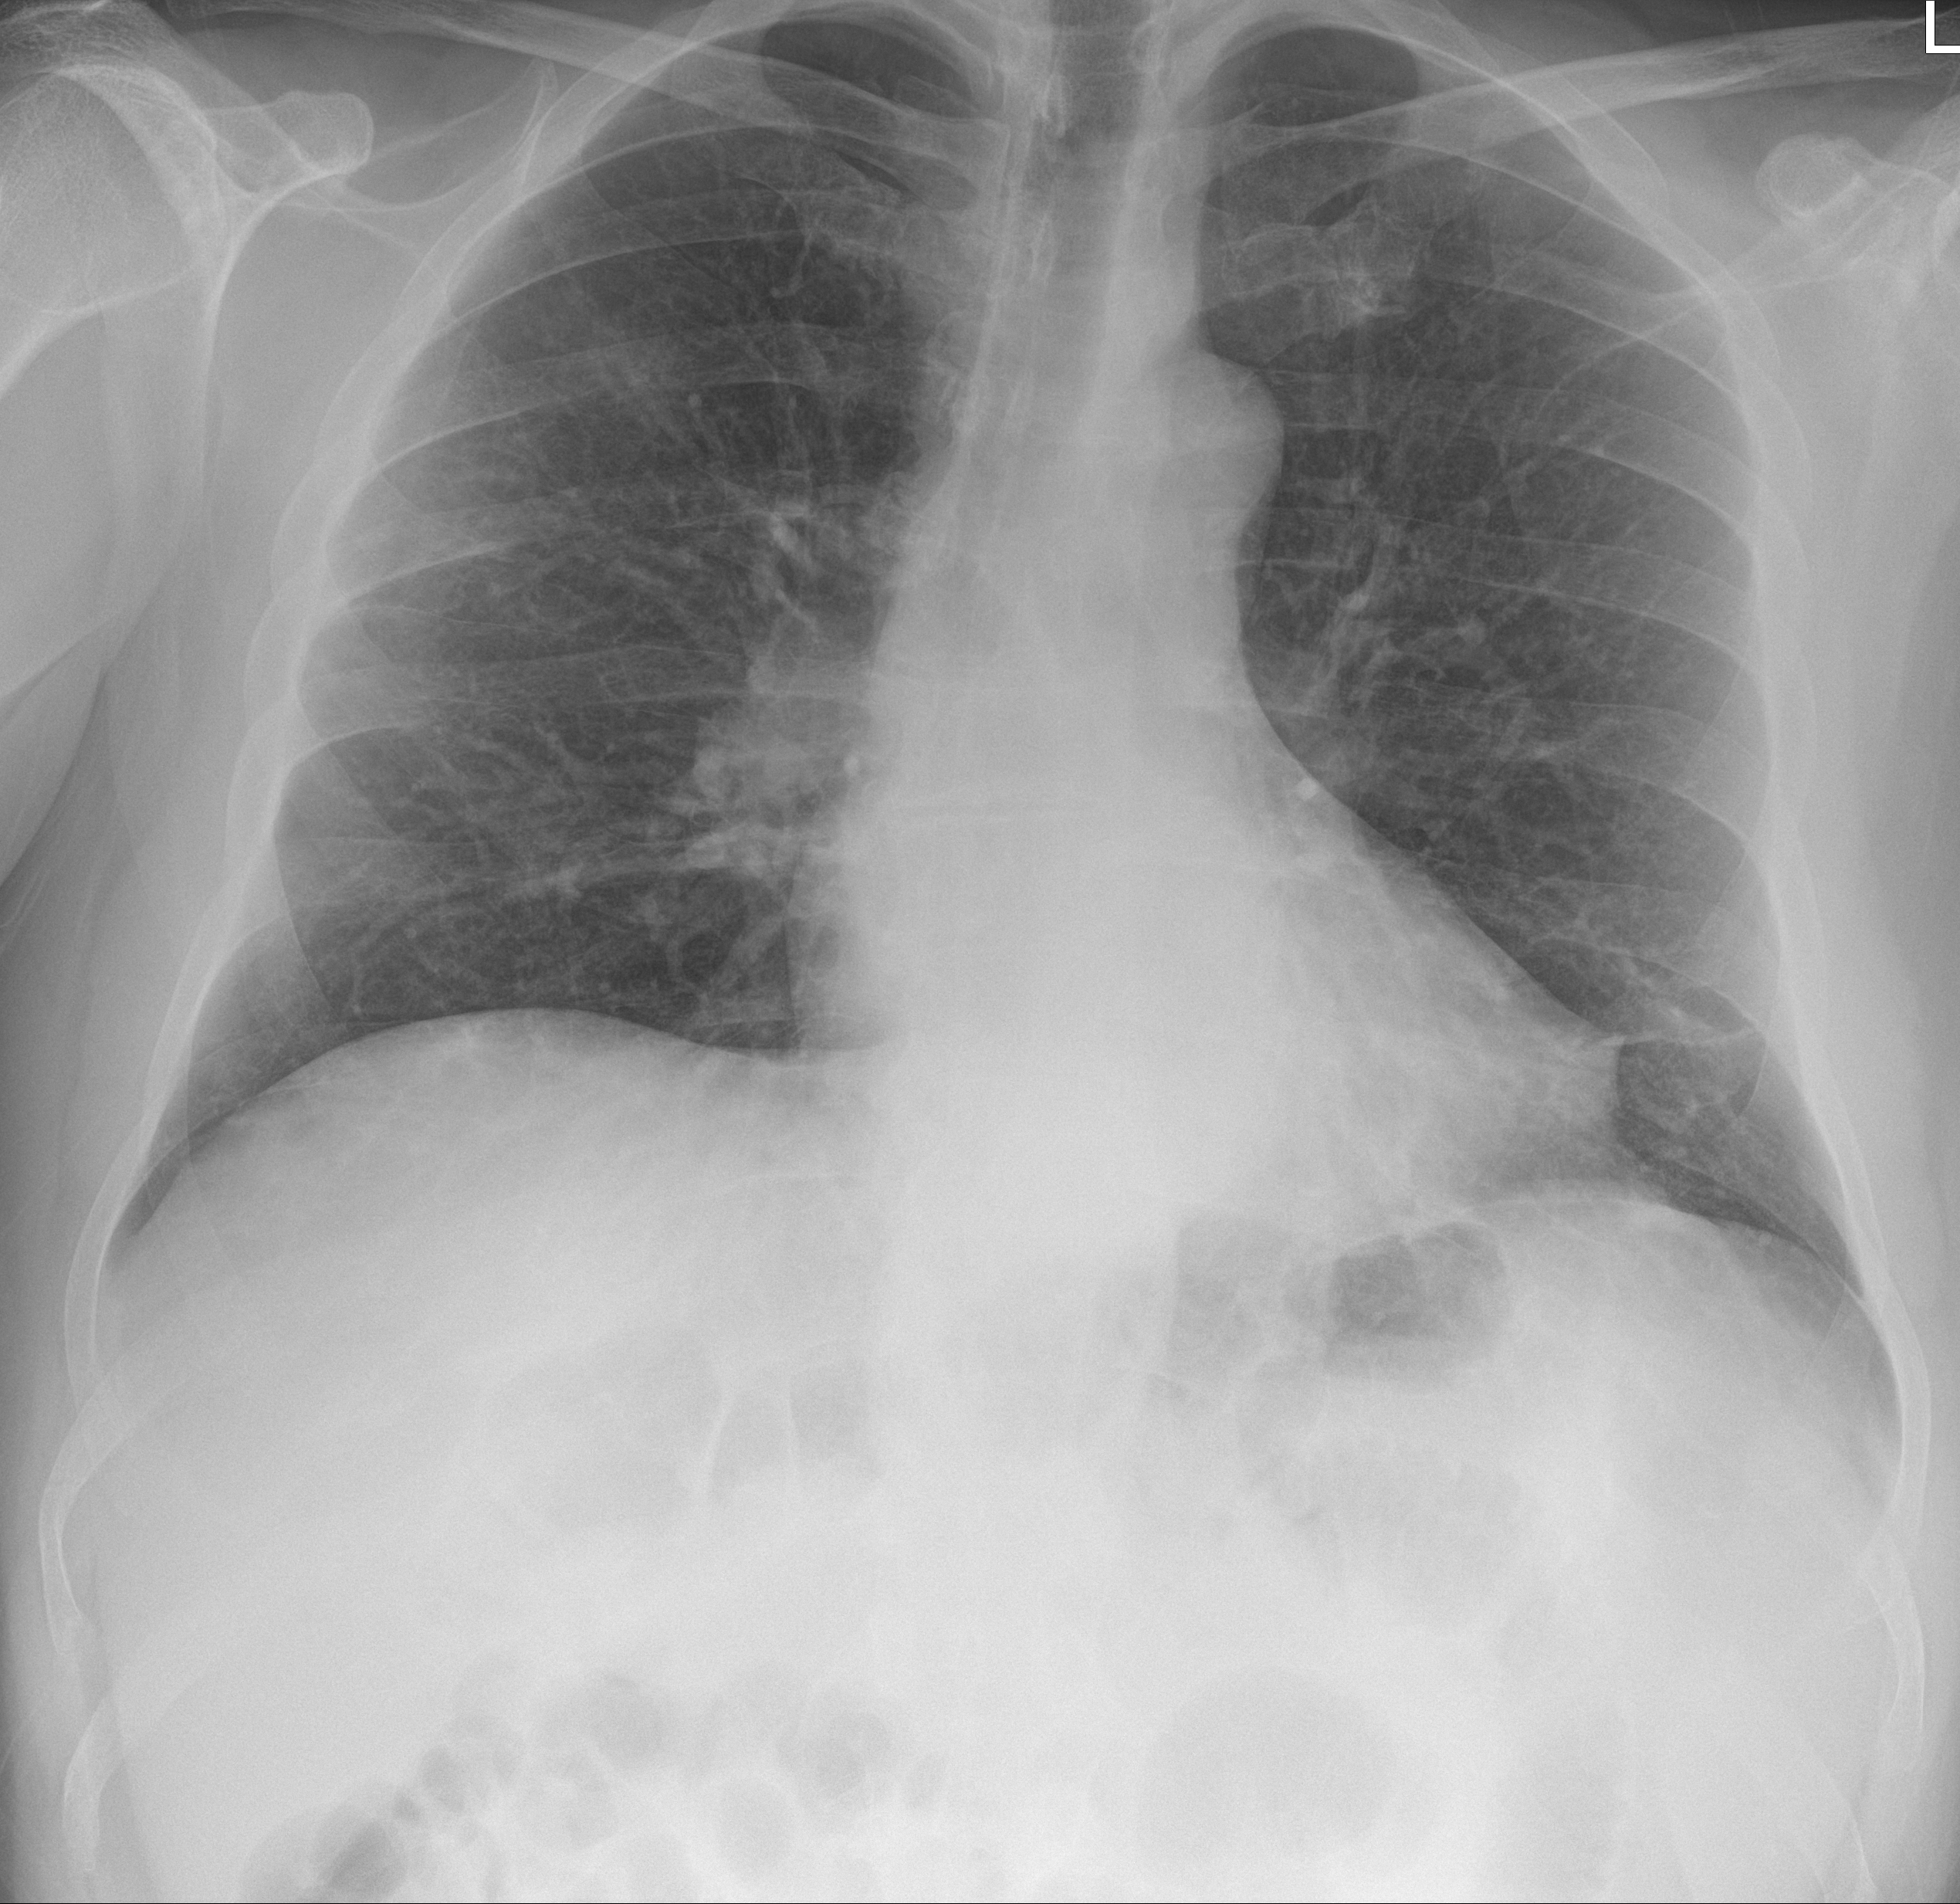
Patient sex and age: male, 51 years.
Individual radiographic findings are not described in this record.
This is a chest radiograph in the PA (posteroanterior) projection.
SARS-CoV-2 swab:
Positive (virus detected).